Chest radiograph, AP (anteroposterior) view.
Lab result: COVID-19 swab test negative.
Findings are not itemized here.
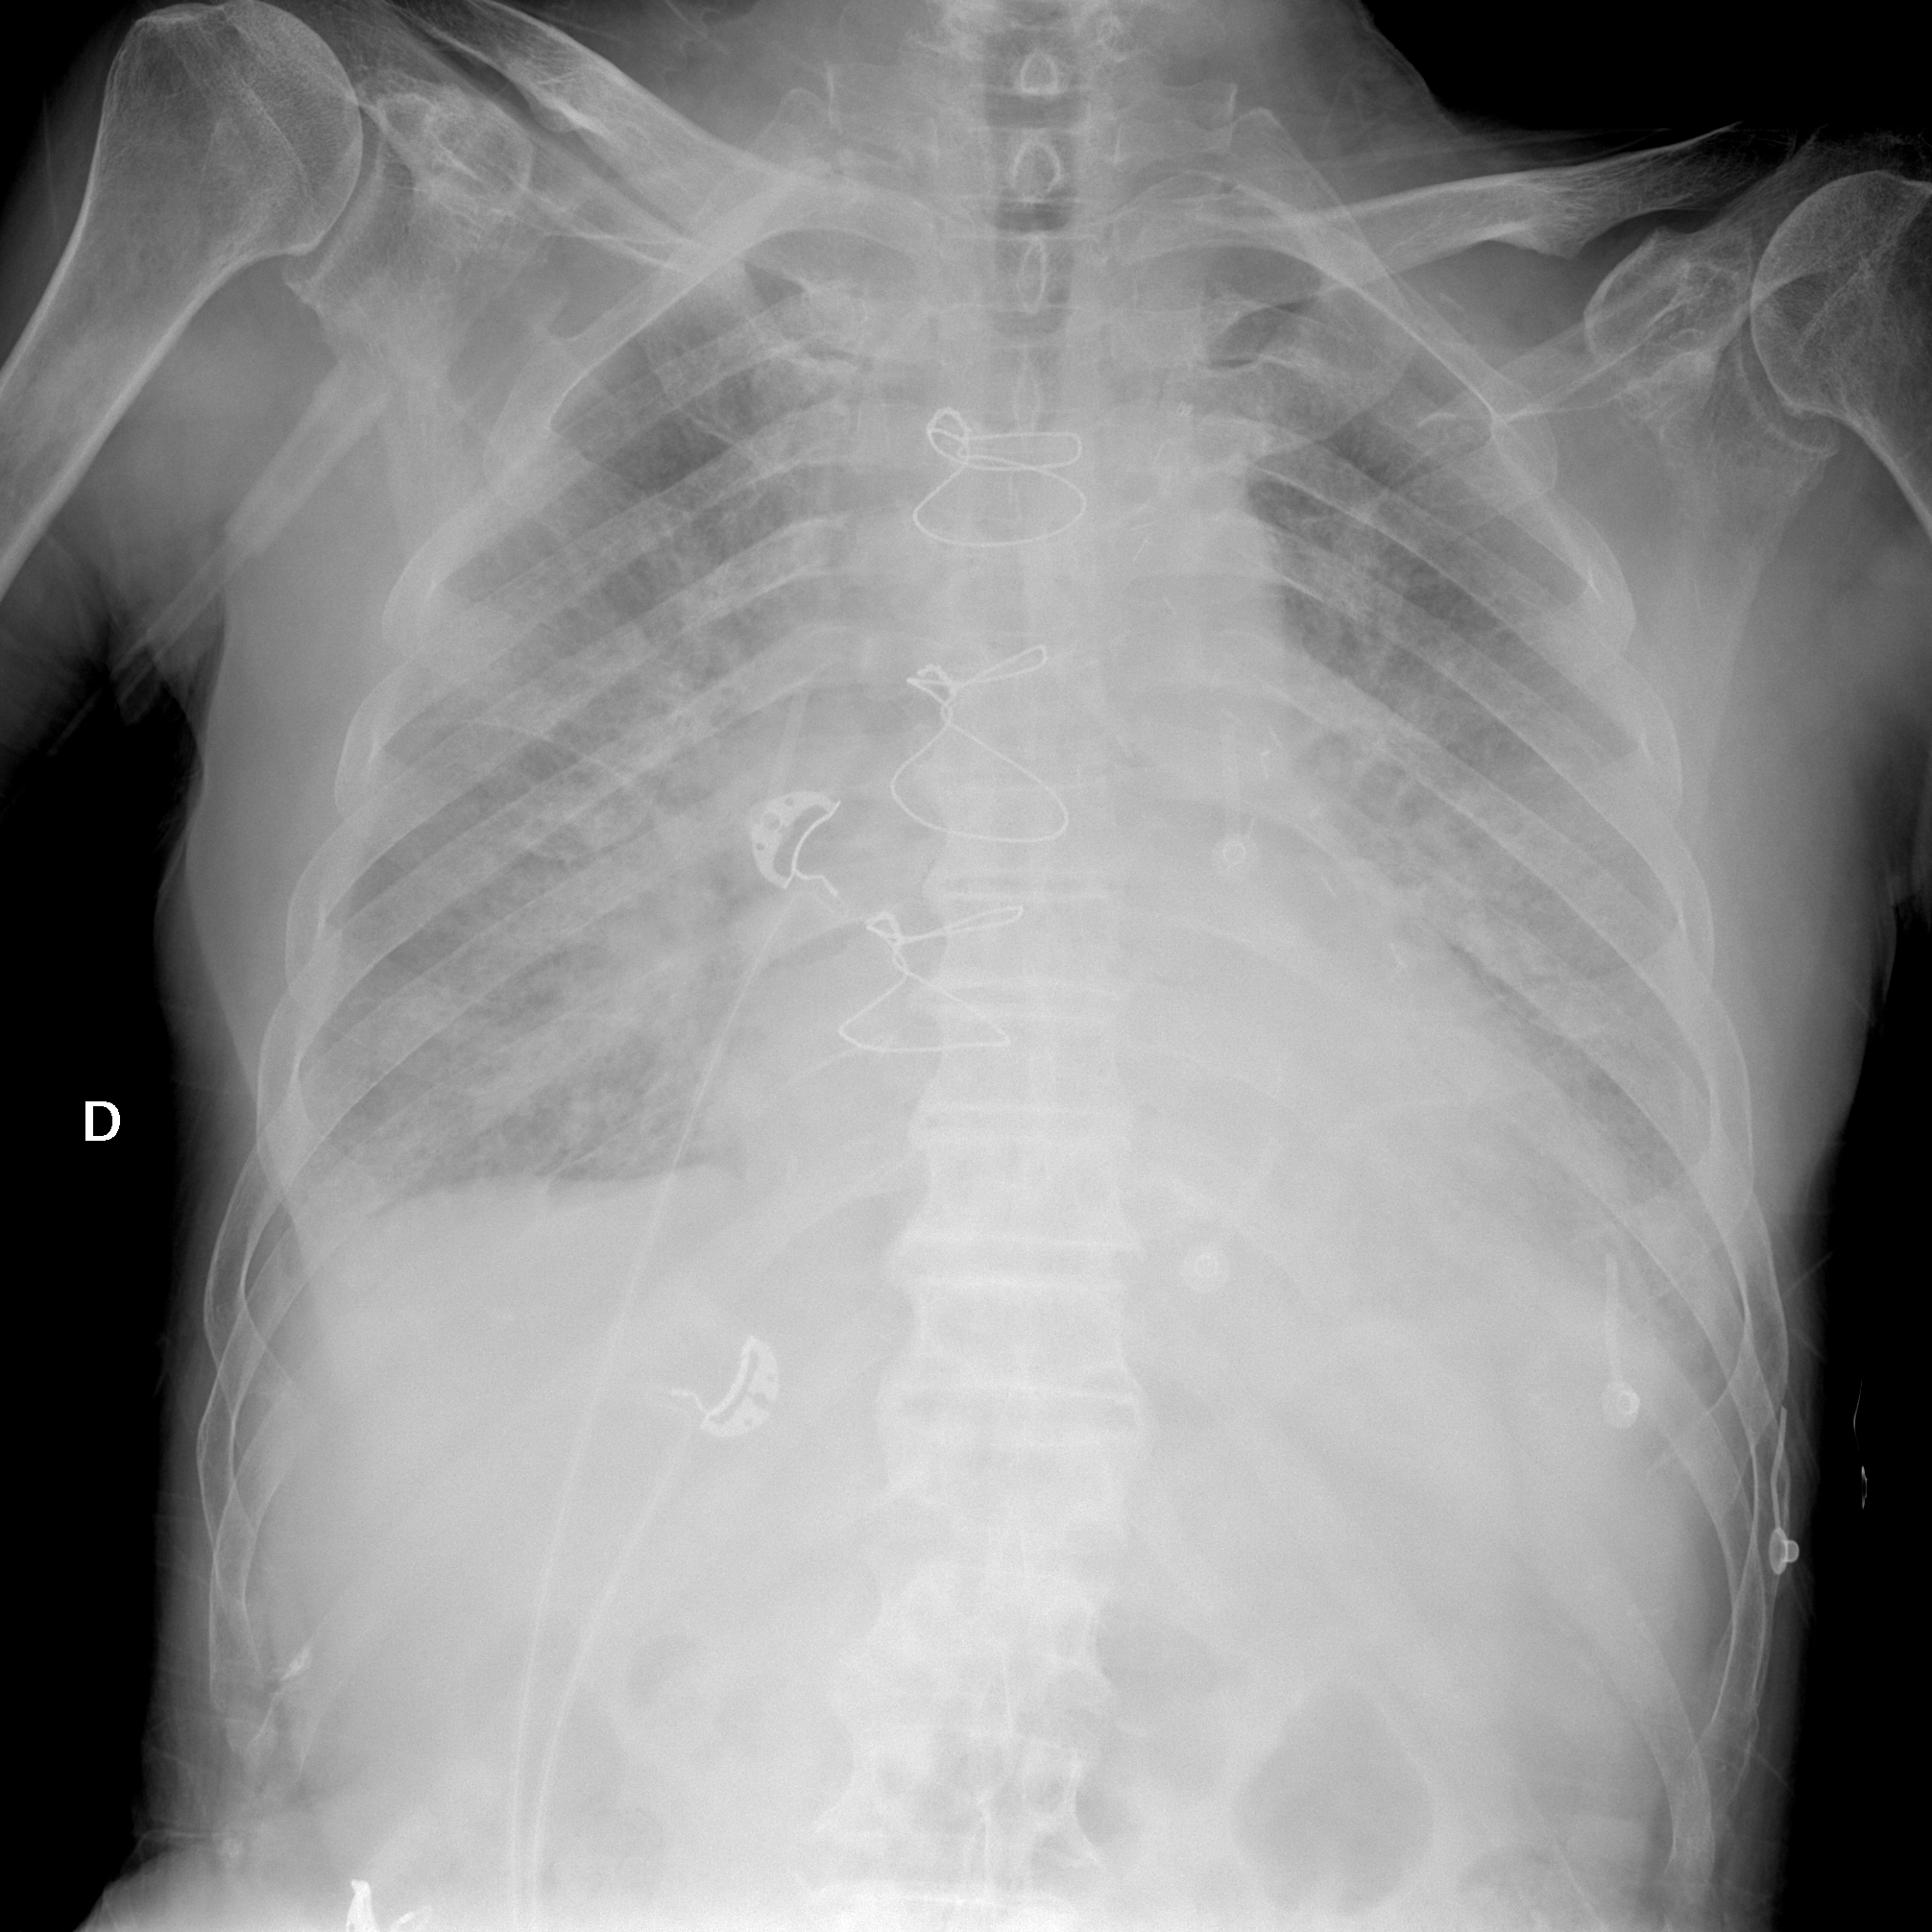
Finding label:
Abnormal finding present.